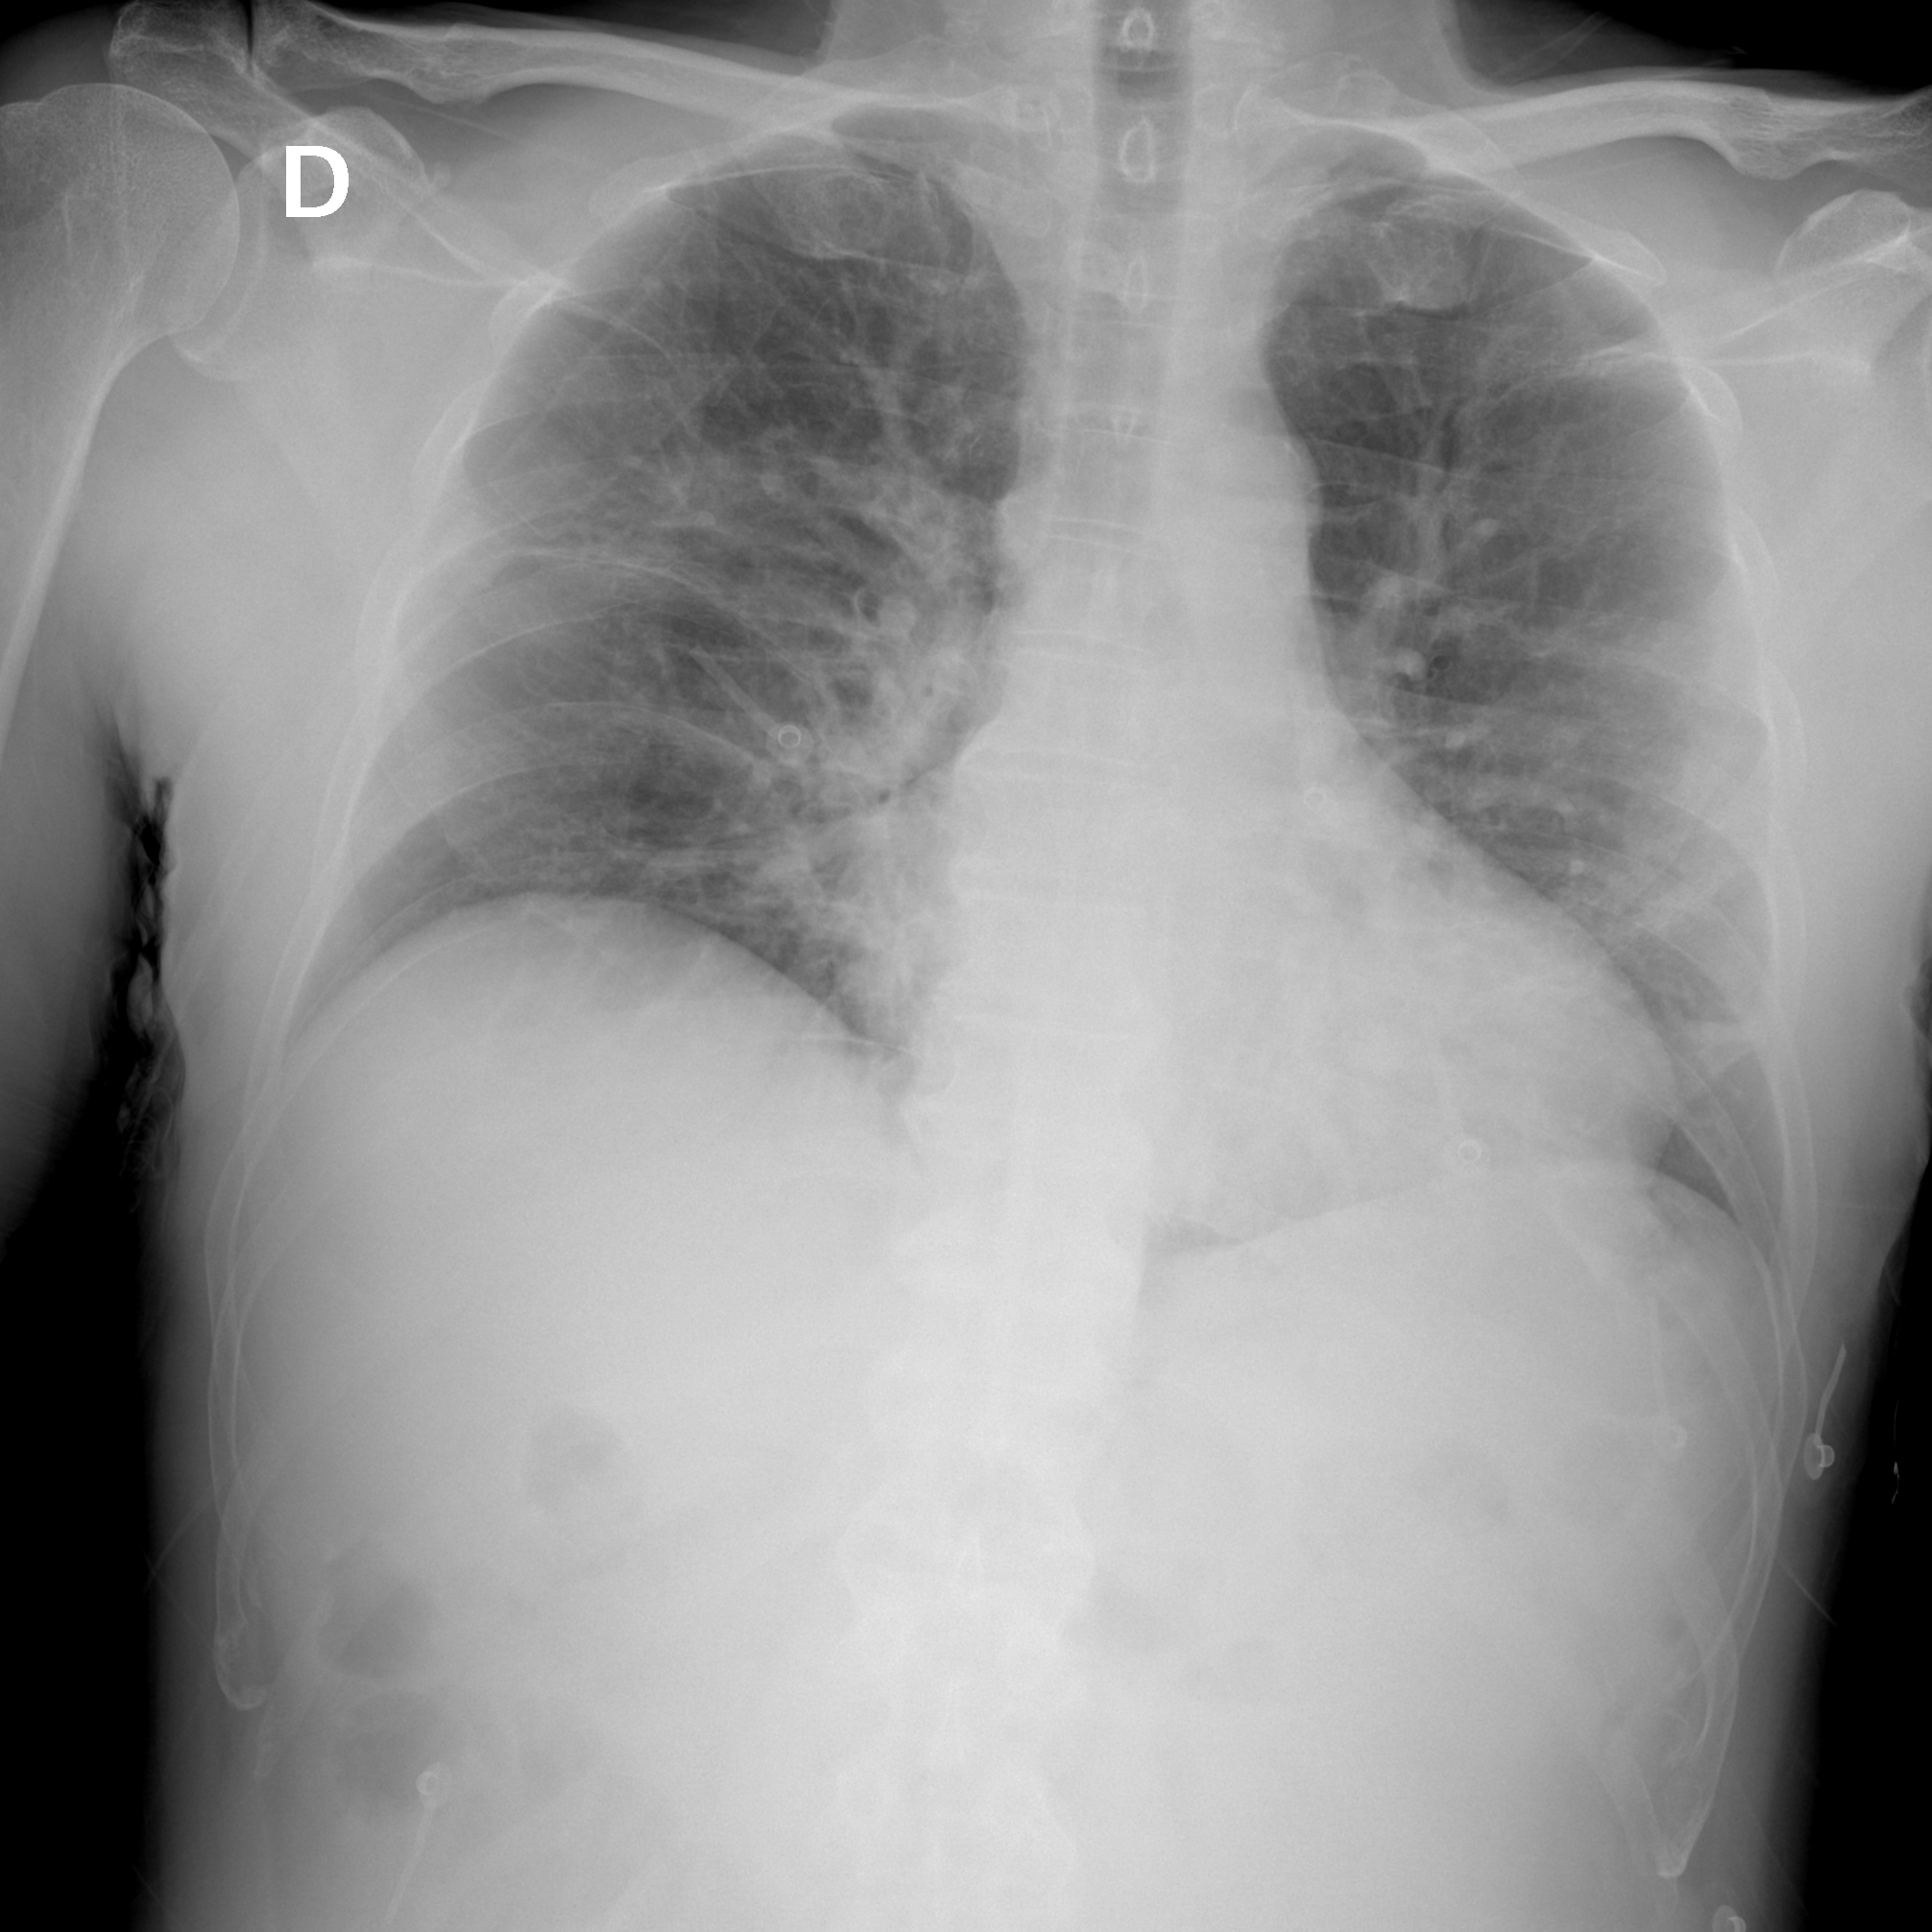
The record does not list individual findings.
Plain film of the chest, anteroposterior (AP) view.
SARS-CoV-2 swab:
Positive (virus detected).